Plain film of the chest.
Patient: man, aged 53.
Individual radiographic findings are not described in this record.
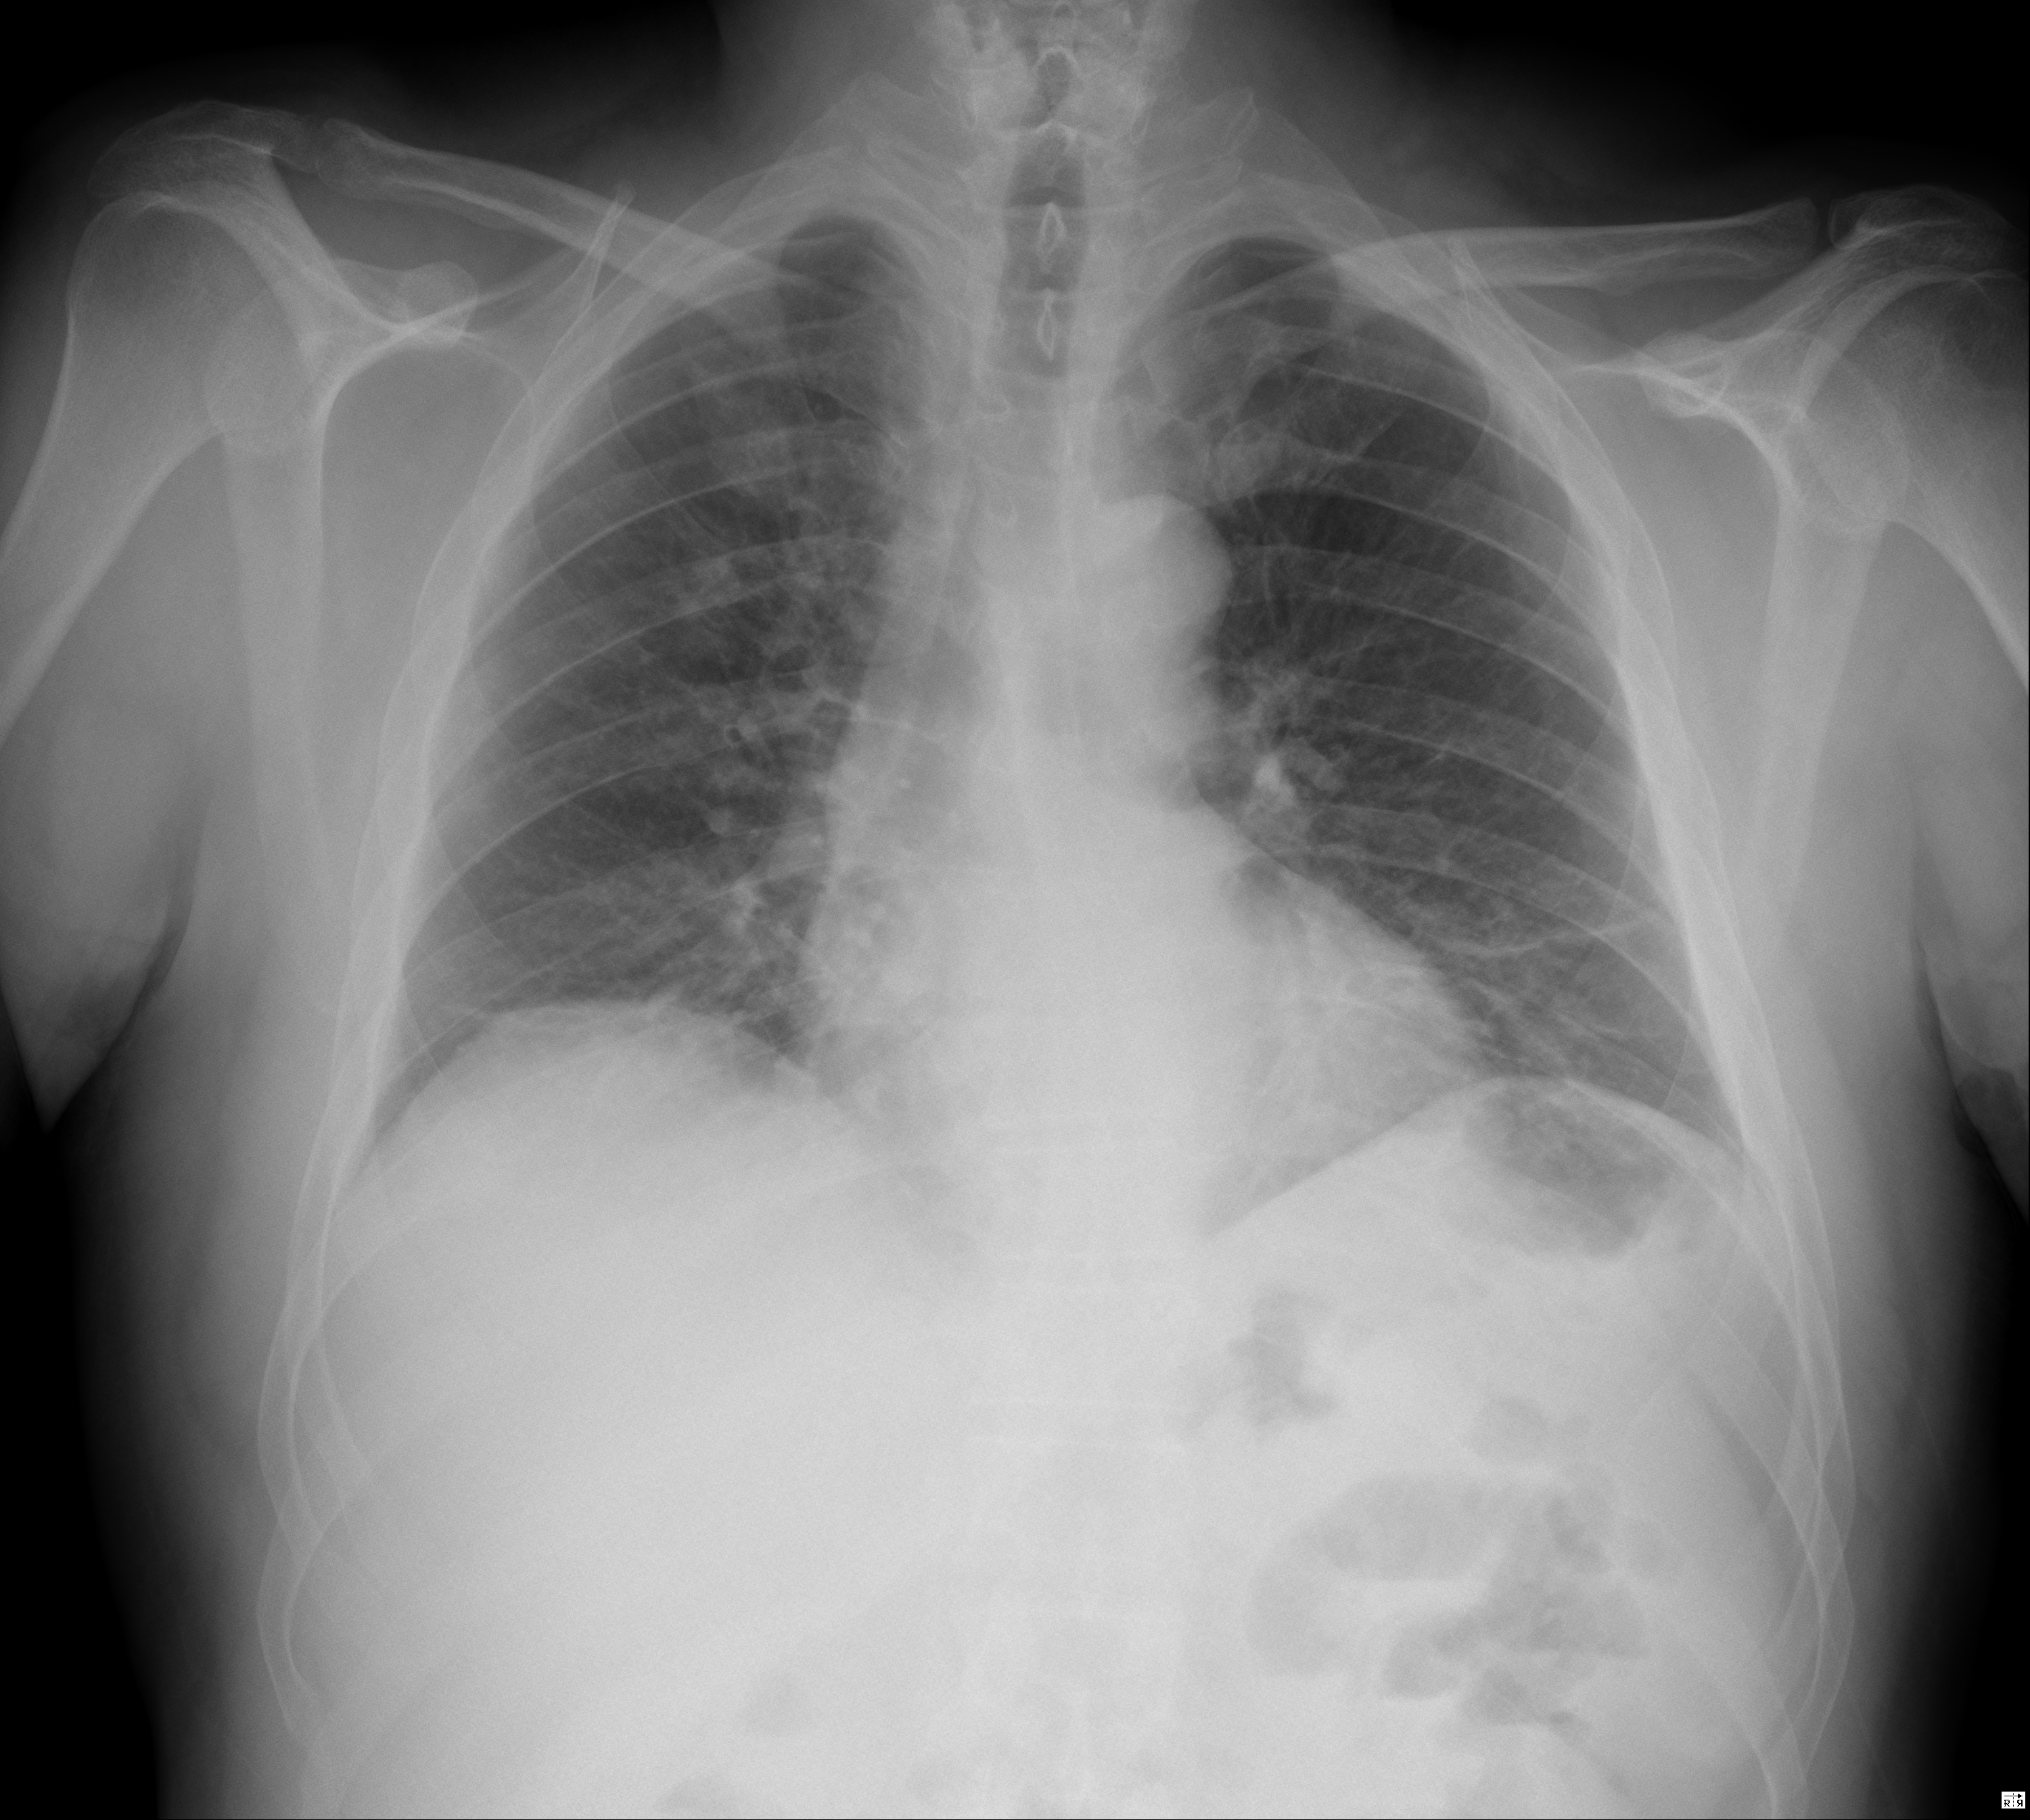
A nasopharyngeal swab confirmed SARS-CoV-2 infection in this patient.